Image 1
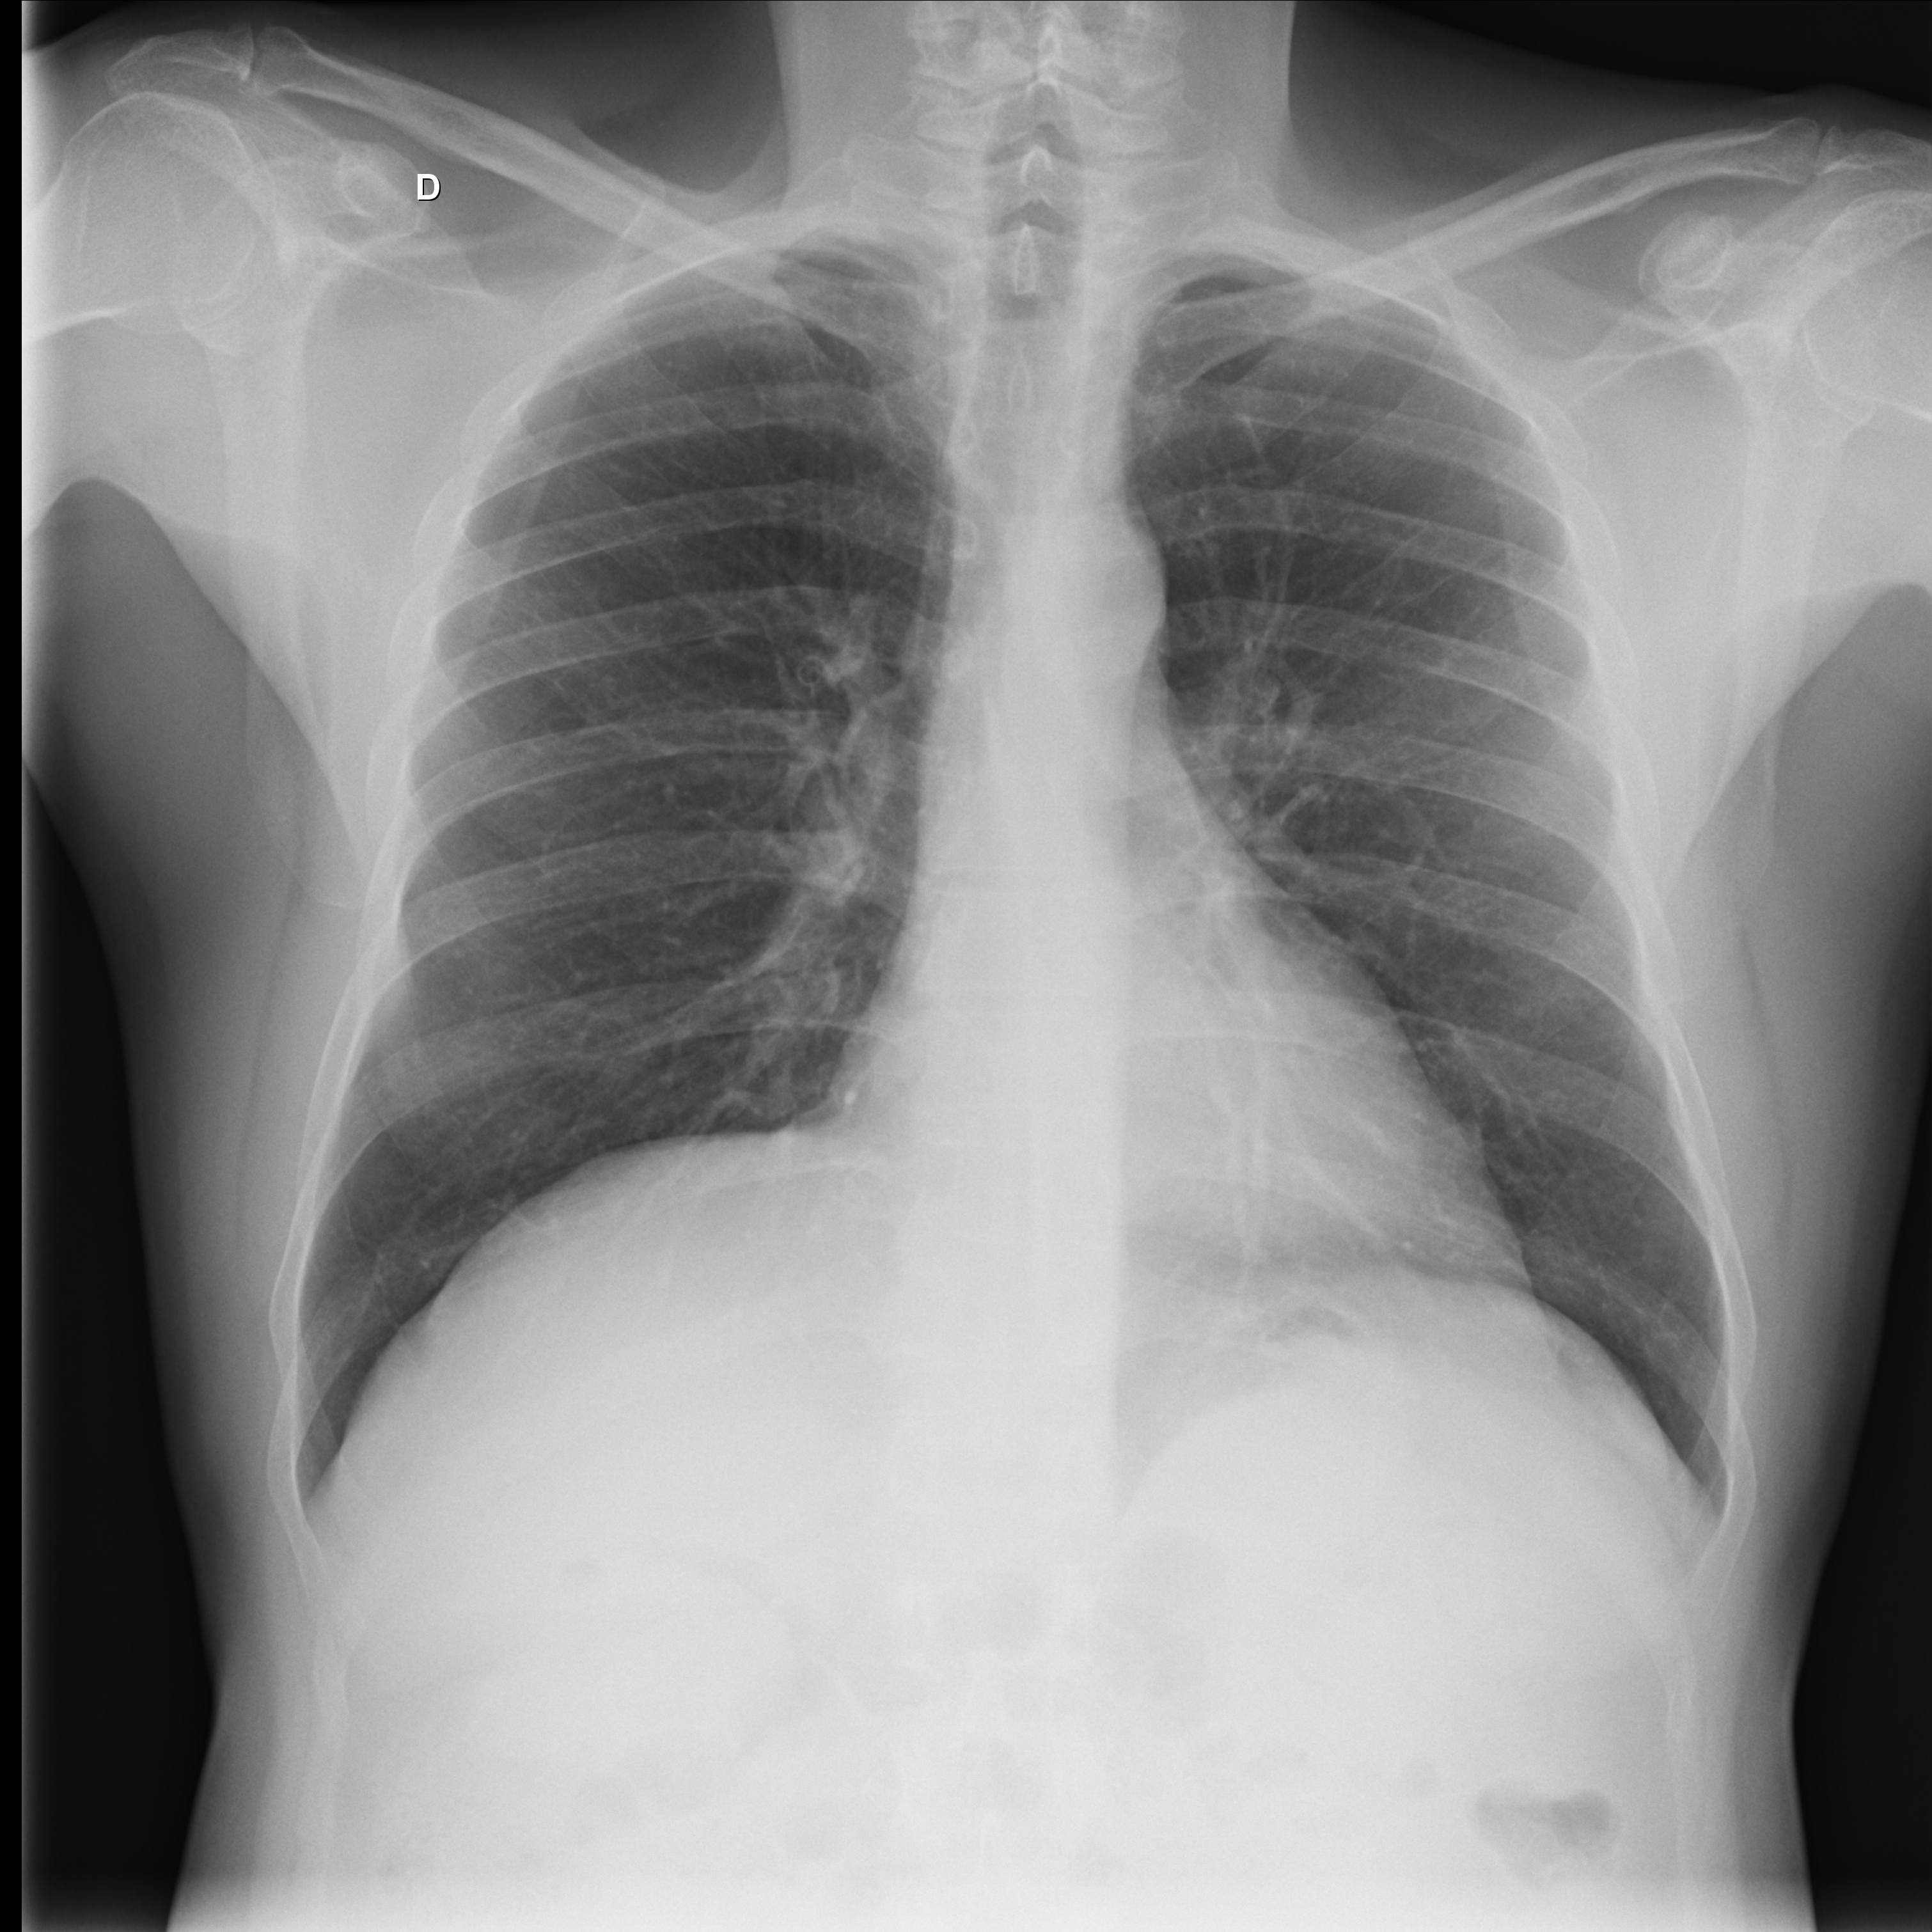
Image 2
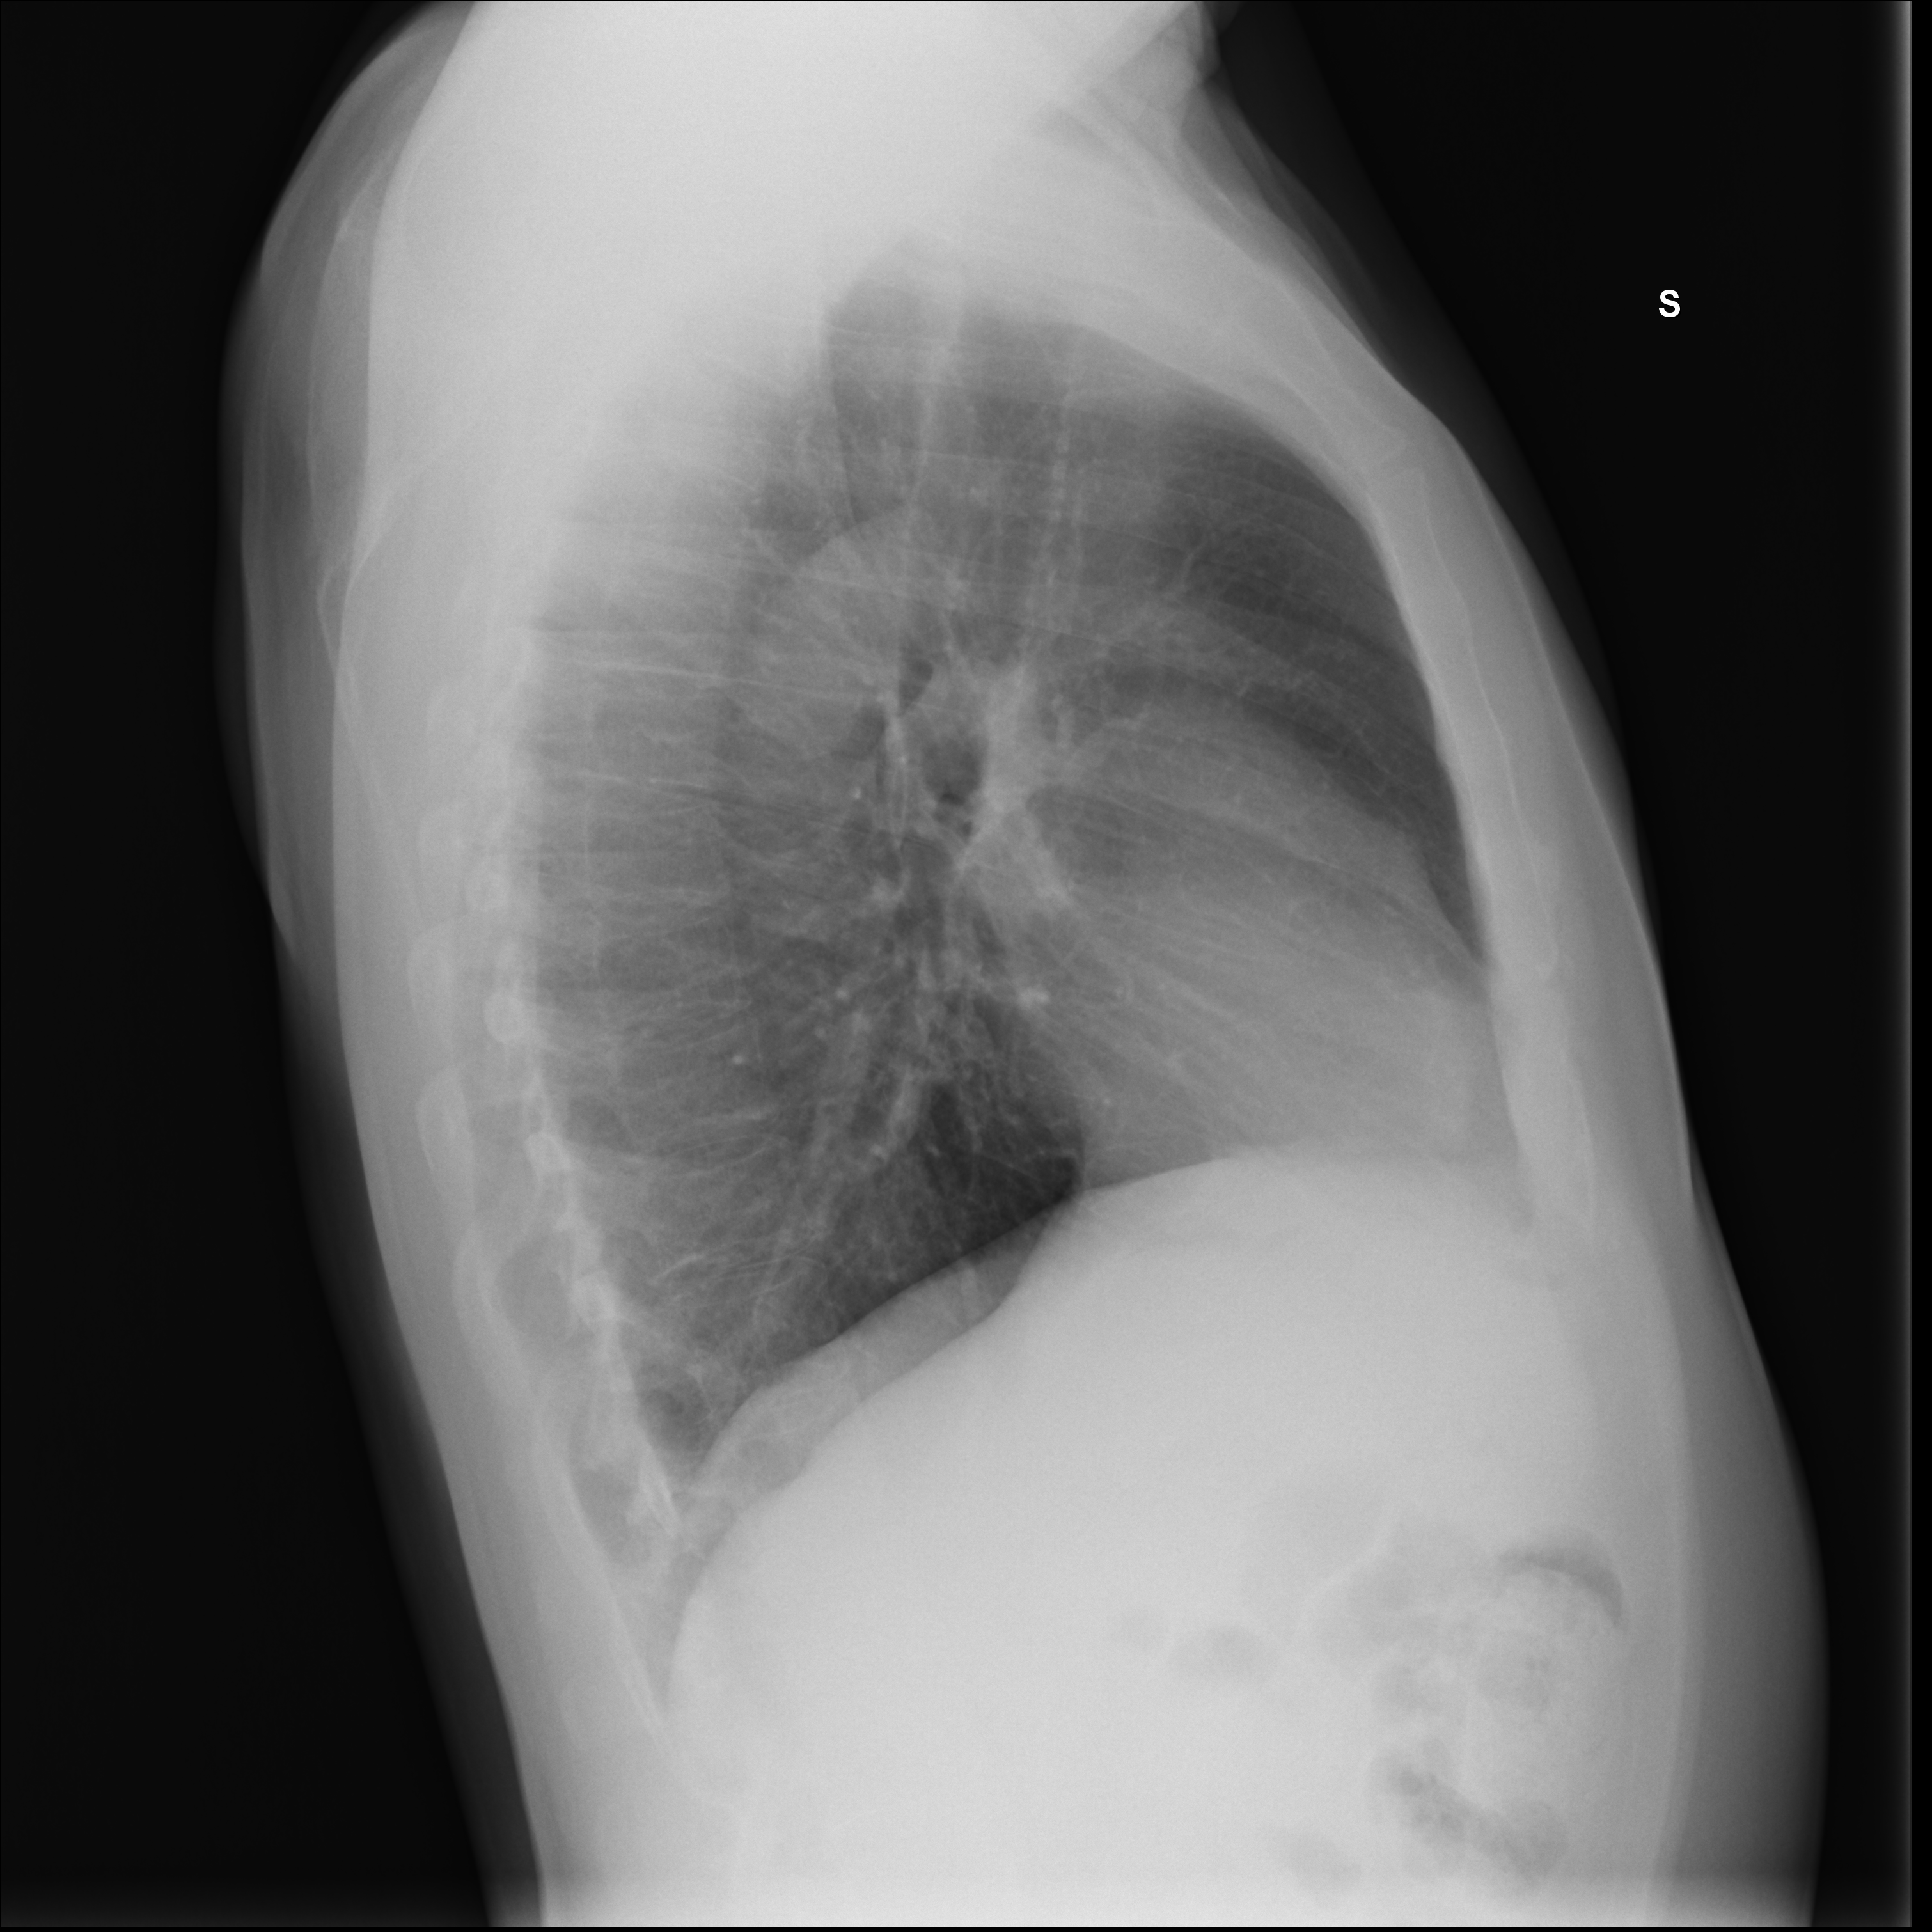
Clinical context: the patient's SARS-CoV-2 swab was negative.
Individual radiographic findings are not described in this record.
{
  "exam": "CXR",
  "projection": "PA (Image 1), lateral (Image 2)",
  "recorded_assessment": "no apparent lung pathology"
}